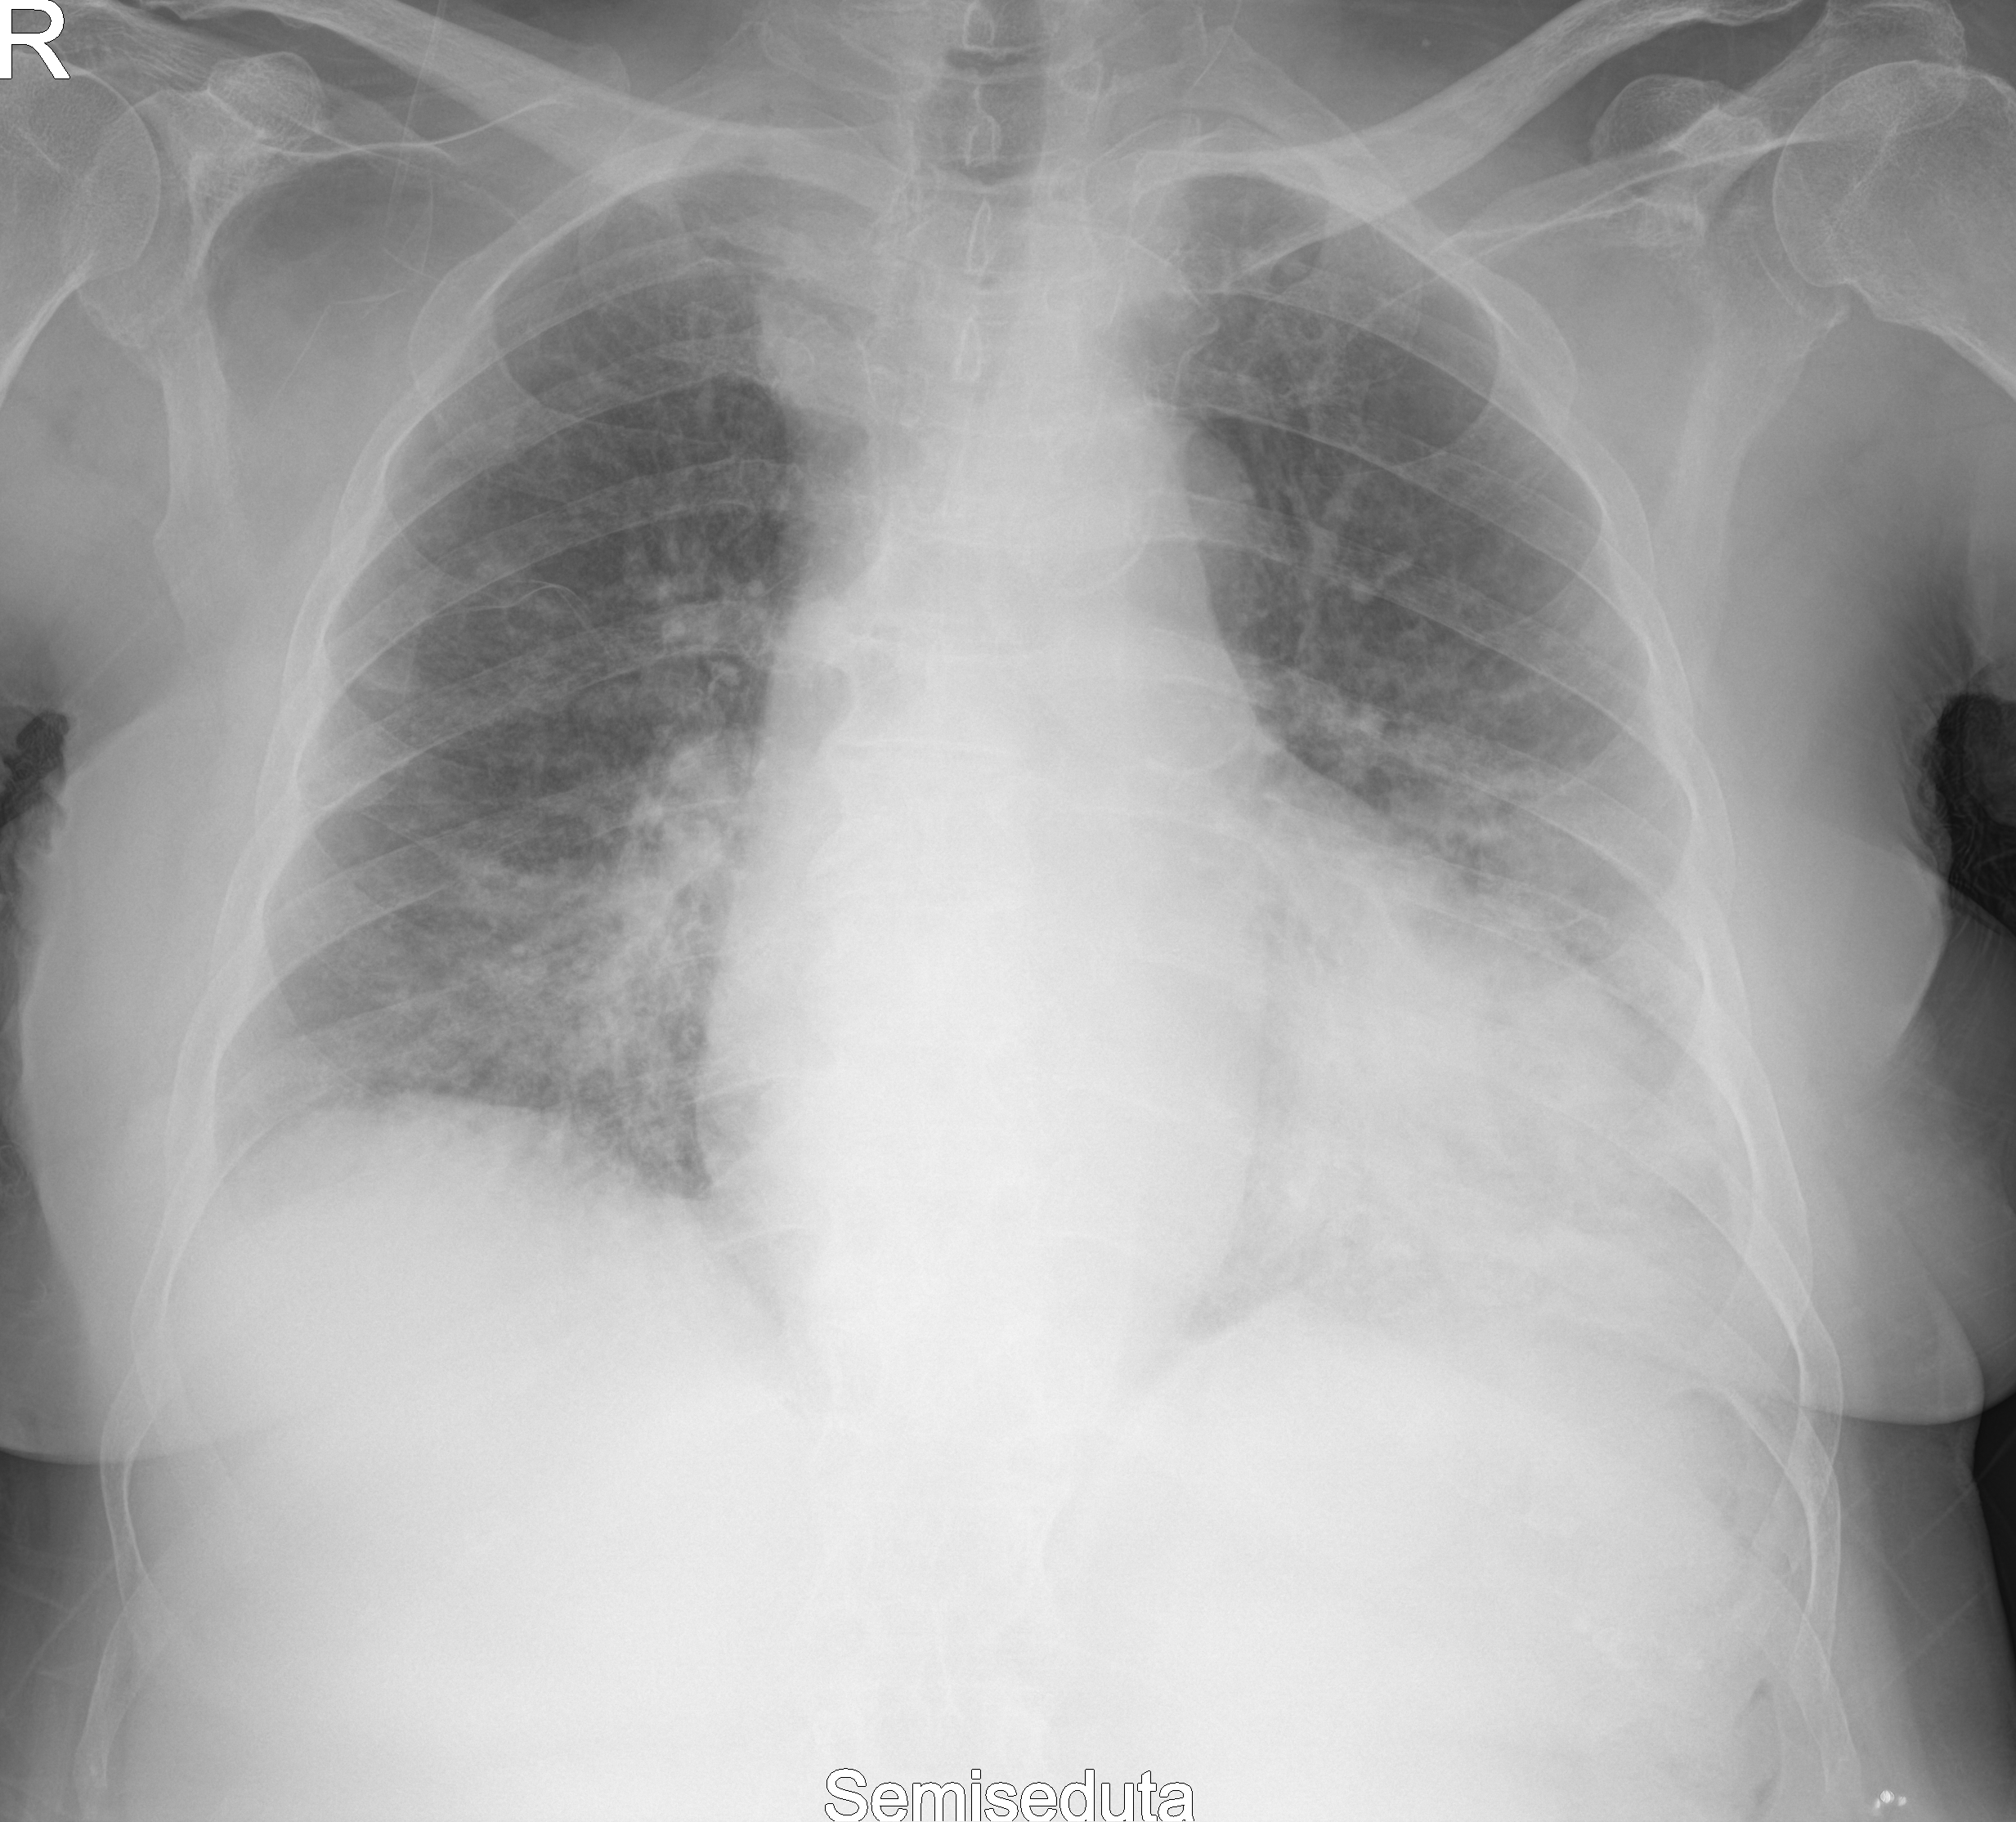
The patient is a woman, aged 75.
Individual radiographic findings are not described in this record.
This is a chest radiograph in the anteroposterior (AP) projection.
COVID-19 swab result:
Positive (virus detected).